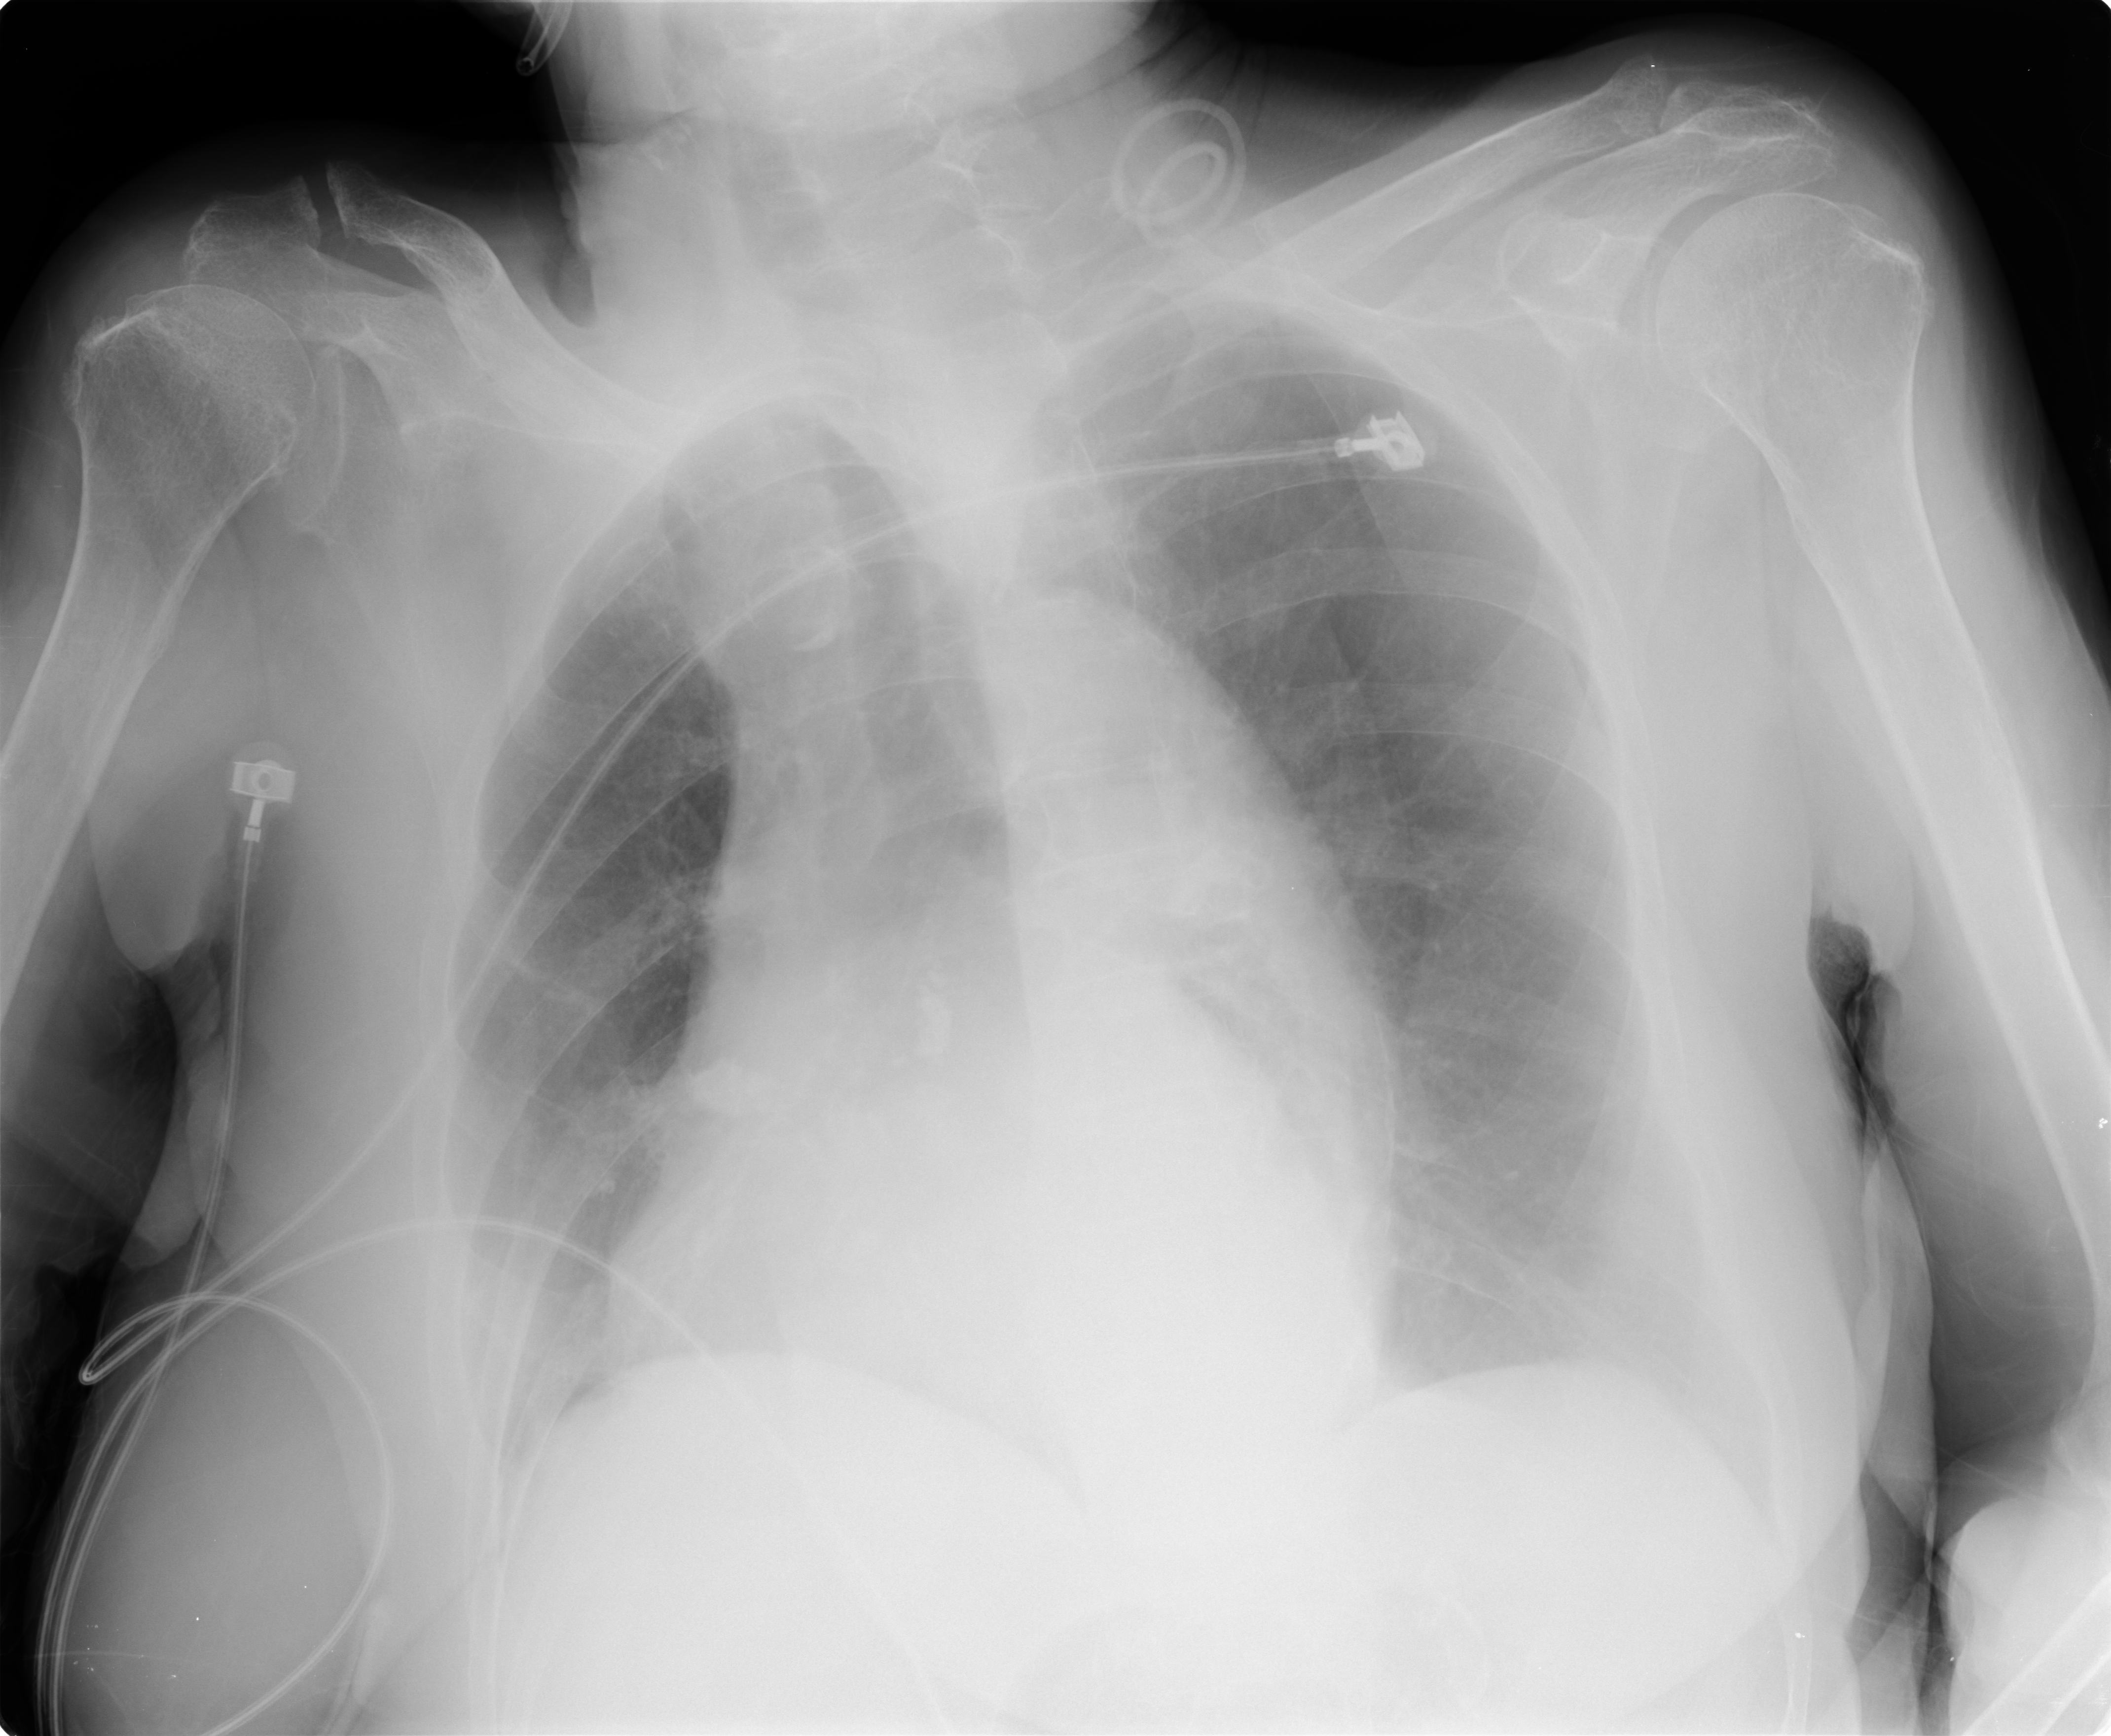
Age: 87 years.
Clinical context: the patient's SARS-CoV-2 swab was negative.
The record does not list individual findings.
{"study": "CXR", "patient_sex": "female", "radiologist_label": "no apparent lung pathology"}